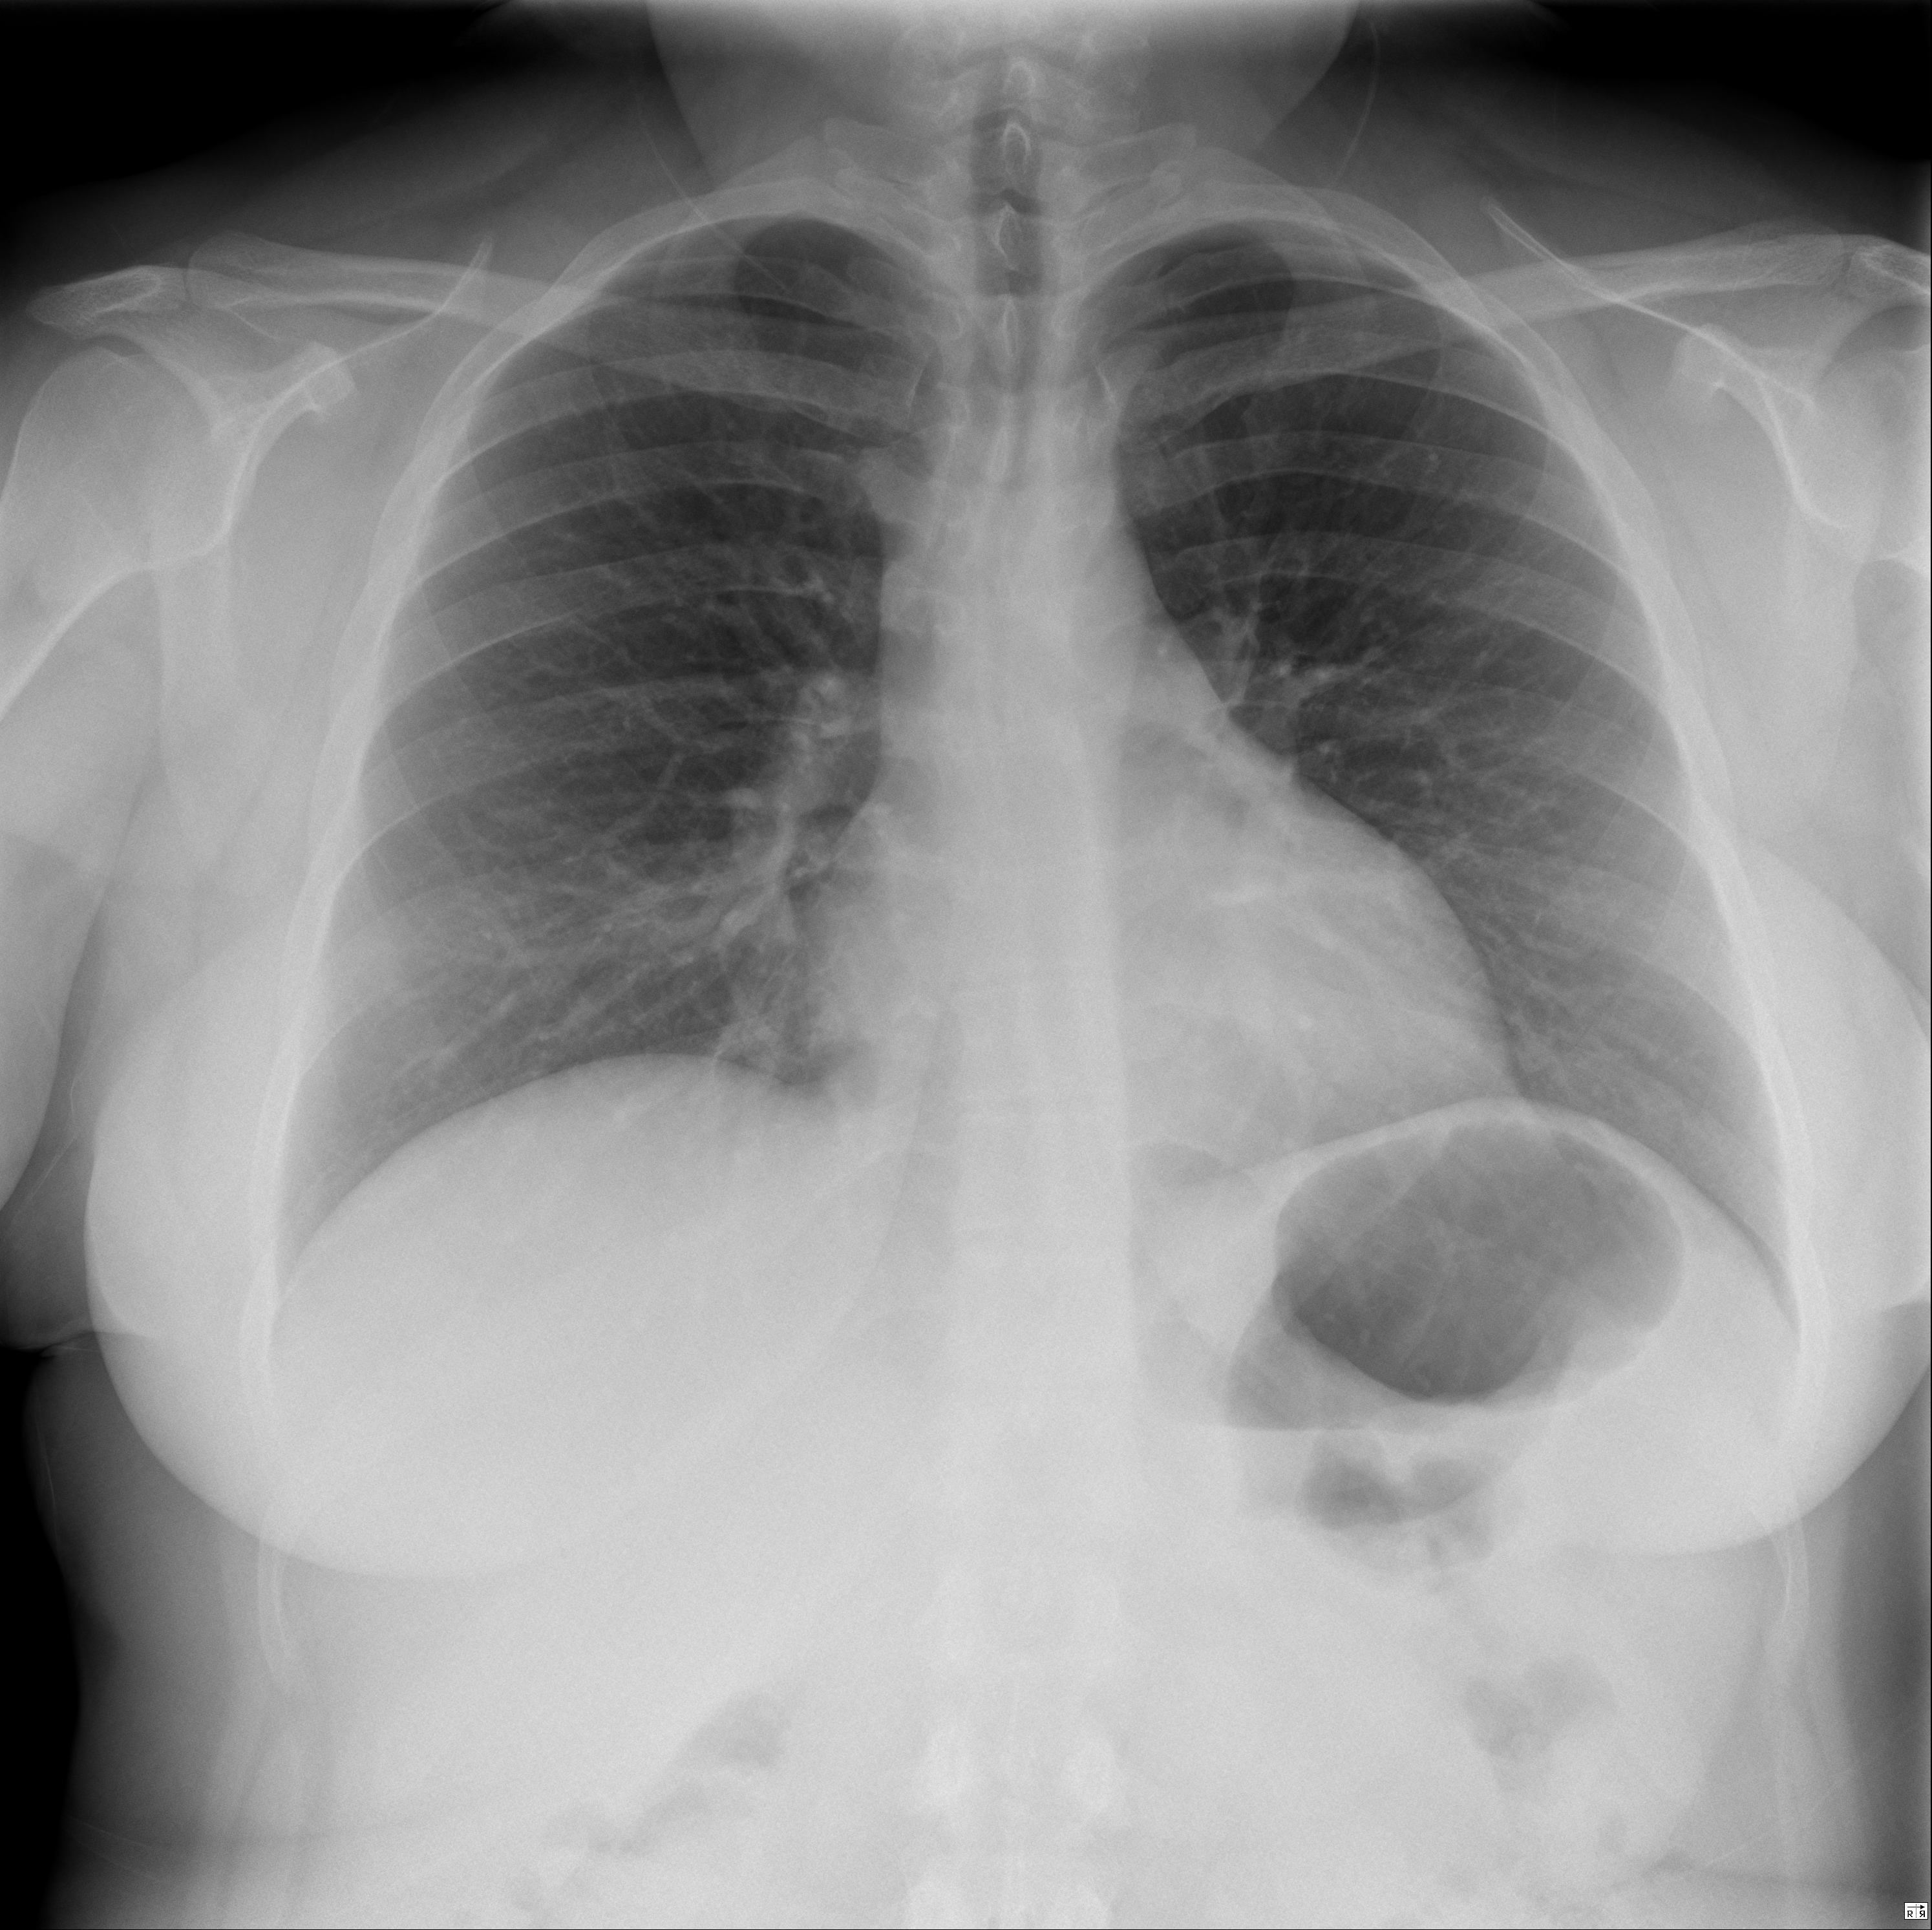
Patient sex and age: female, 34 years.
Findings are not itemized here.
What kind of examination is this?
Radiograph of the thorax, PA projection.
The nasopharyngeal swab was negative for SARS-CoV-2.